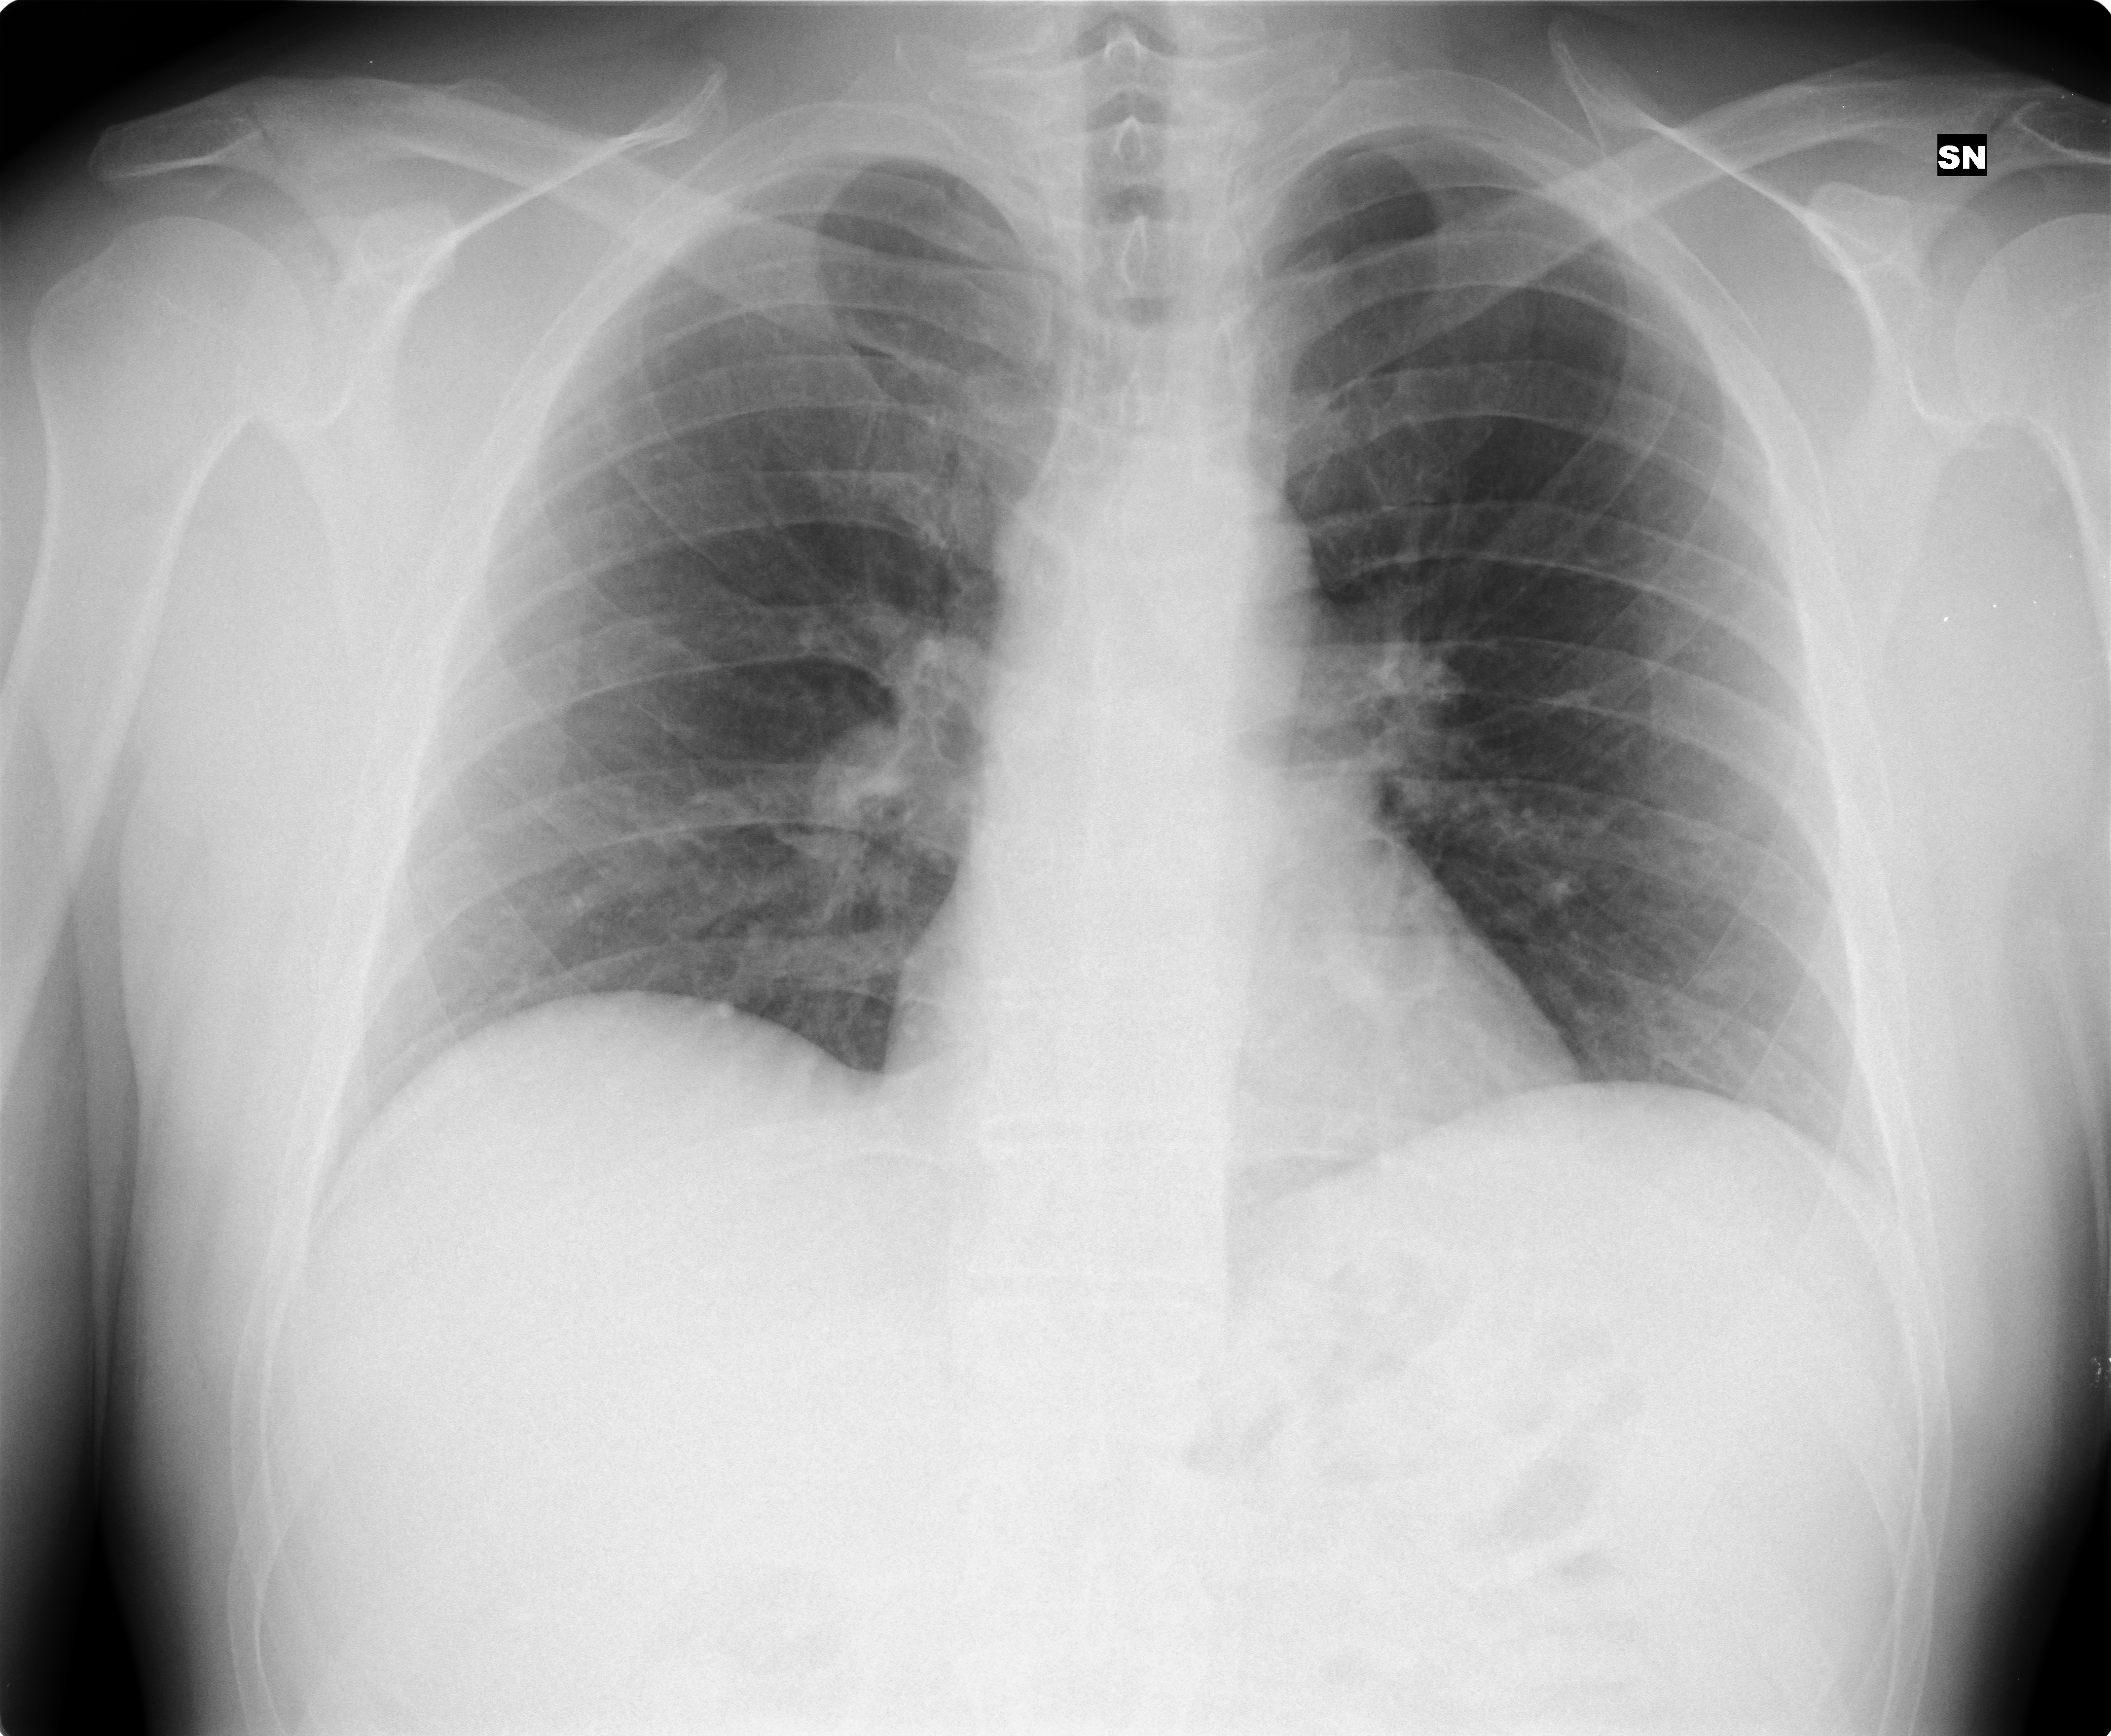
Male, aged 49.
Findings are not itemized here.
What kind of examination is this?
Examination: chest radiograph.
Laboratory testing of a nasopharyngeal swab was negative for SARS-CoV-2.
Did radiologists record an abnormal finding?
No. On radiologist review, no apparent lung pathology was seen.